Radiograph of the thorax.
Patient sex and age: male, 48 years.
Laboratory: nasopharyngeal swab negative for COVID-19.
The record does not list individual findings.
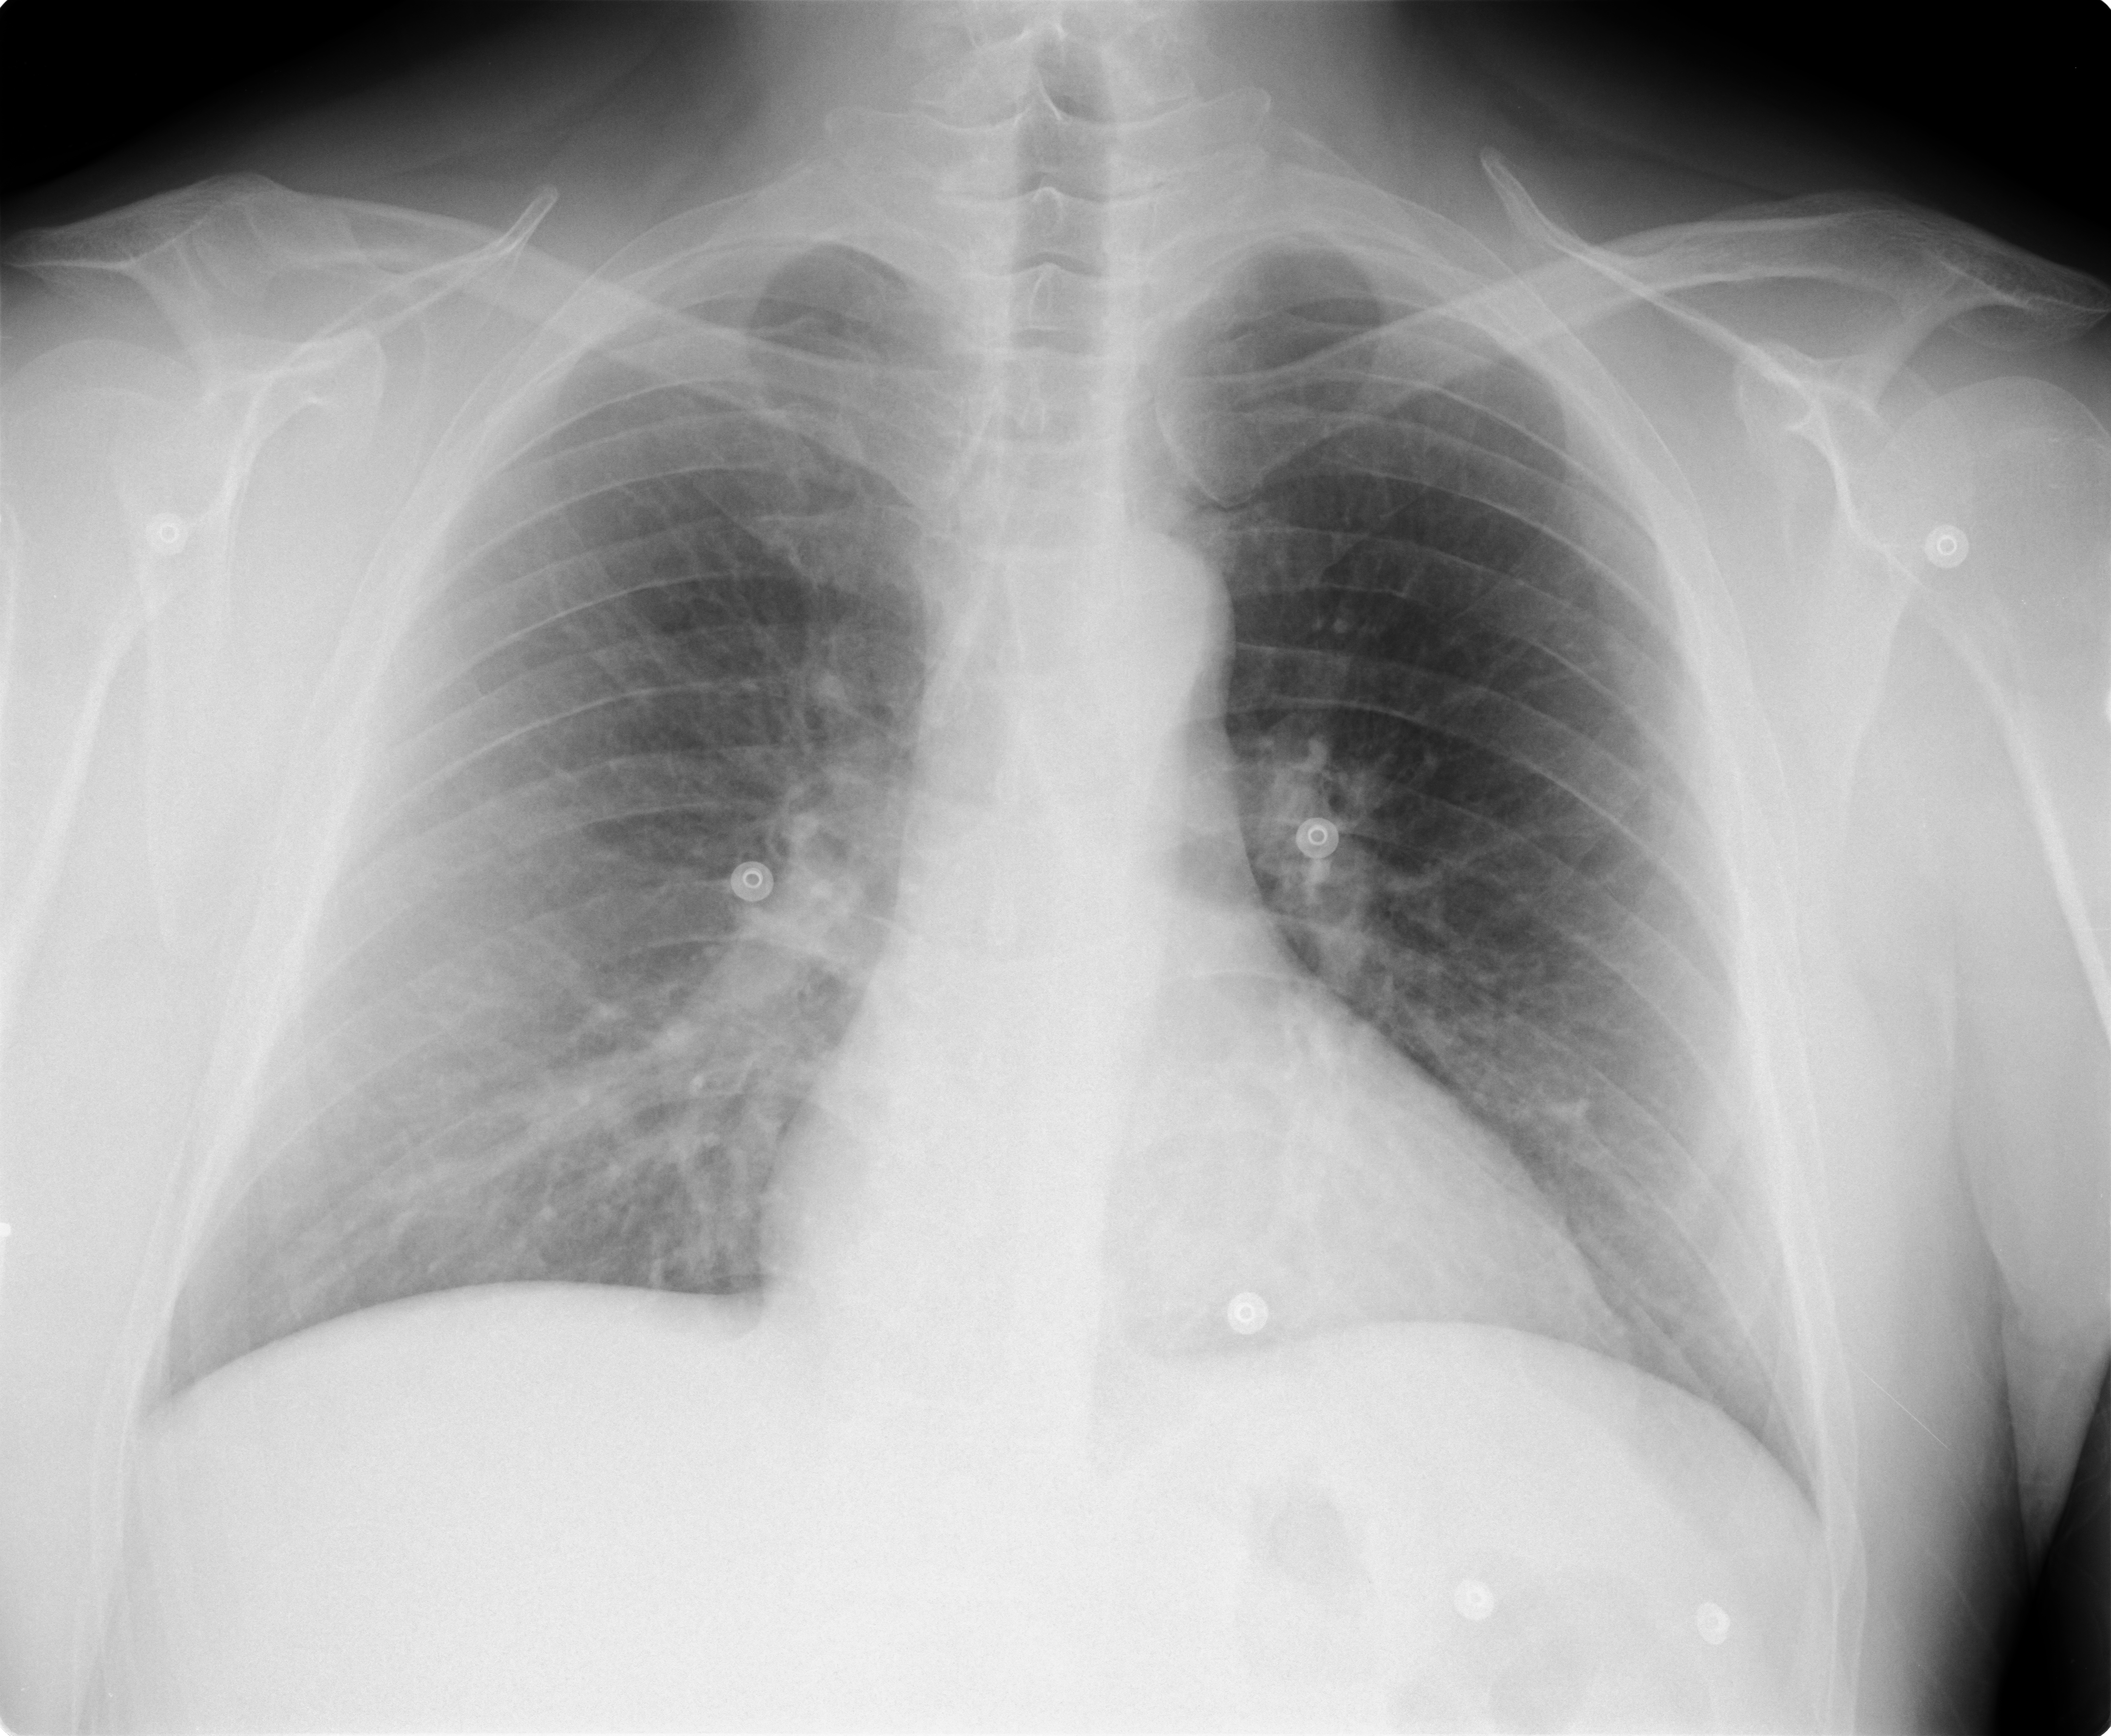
Radiologists recorded no apparent lung abnormality.